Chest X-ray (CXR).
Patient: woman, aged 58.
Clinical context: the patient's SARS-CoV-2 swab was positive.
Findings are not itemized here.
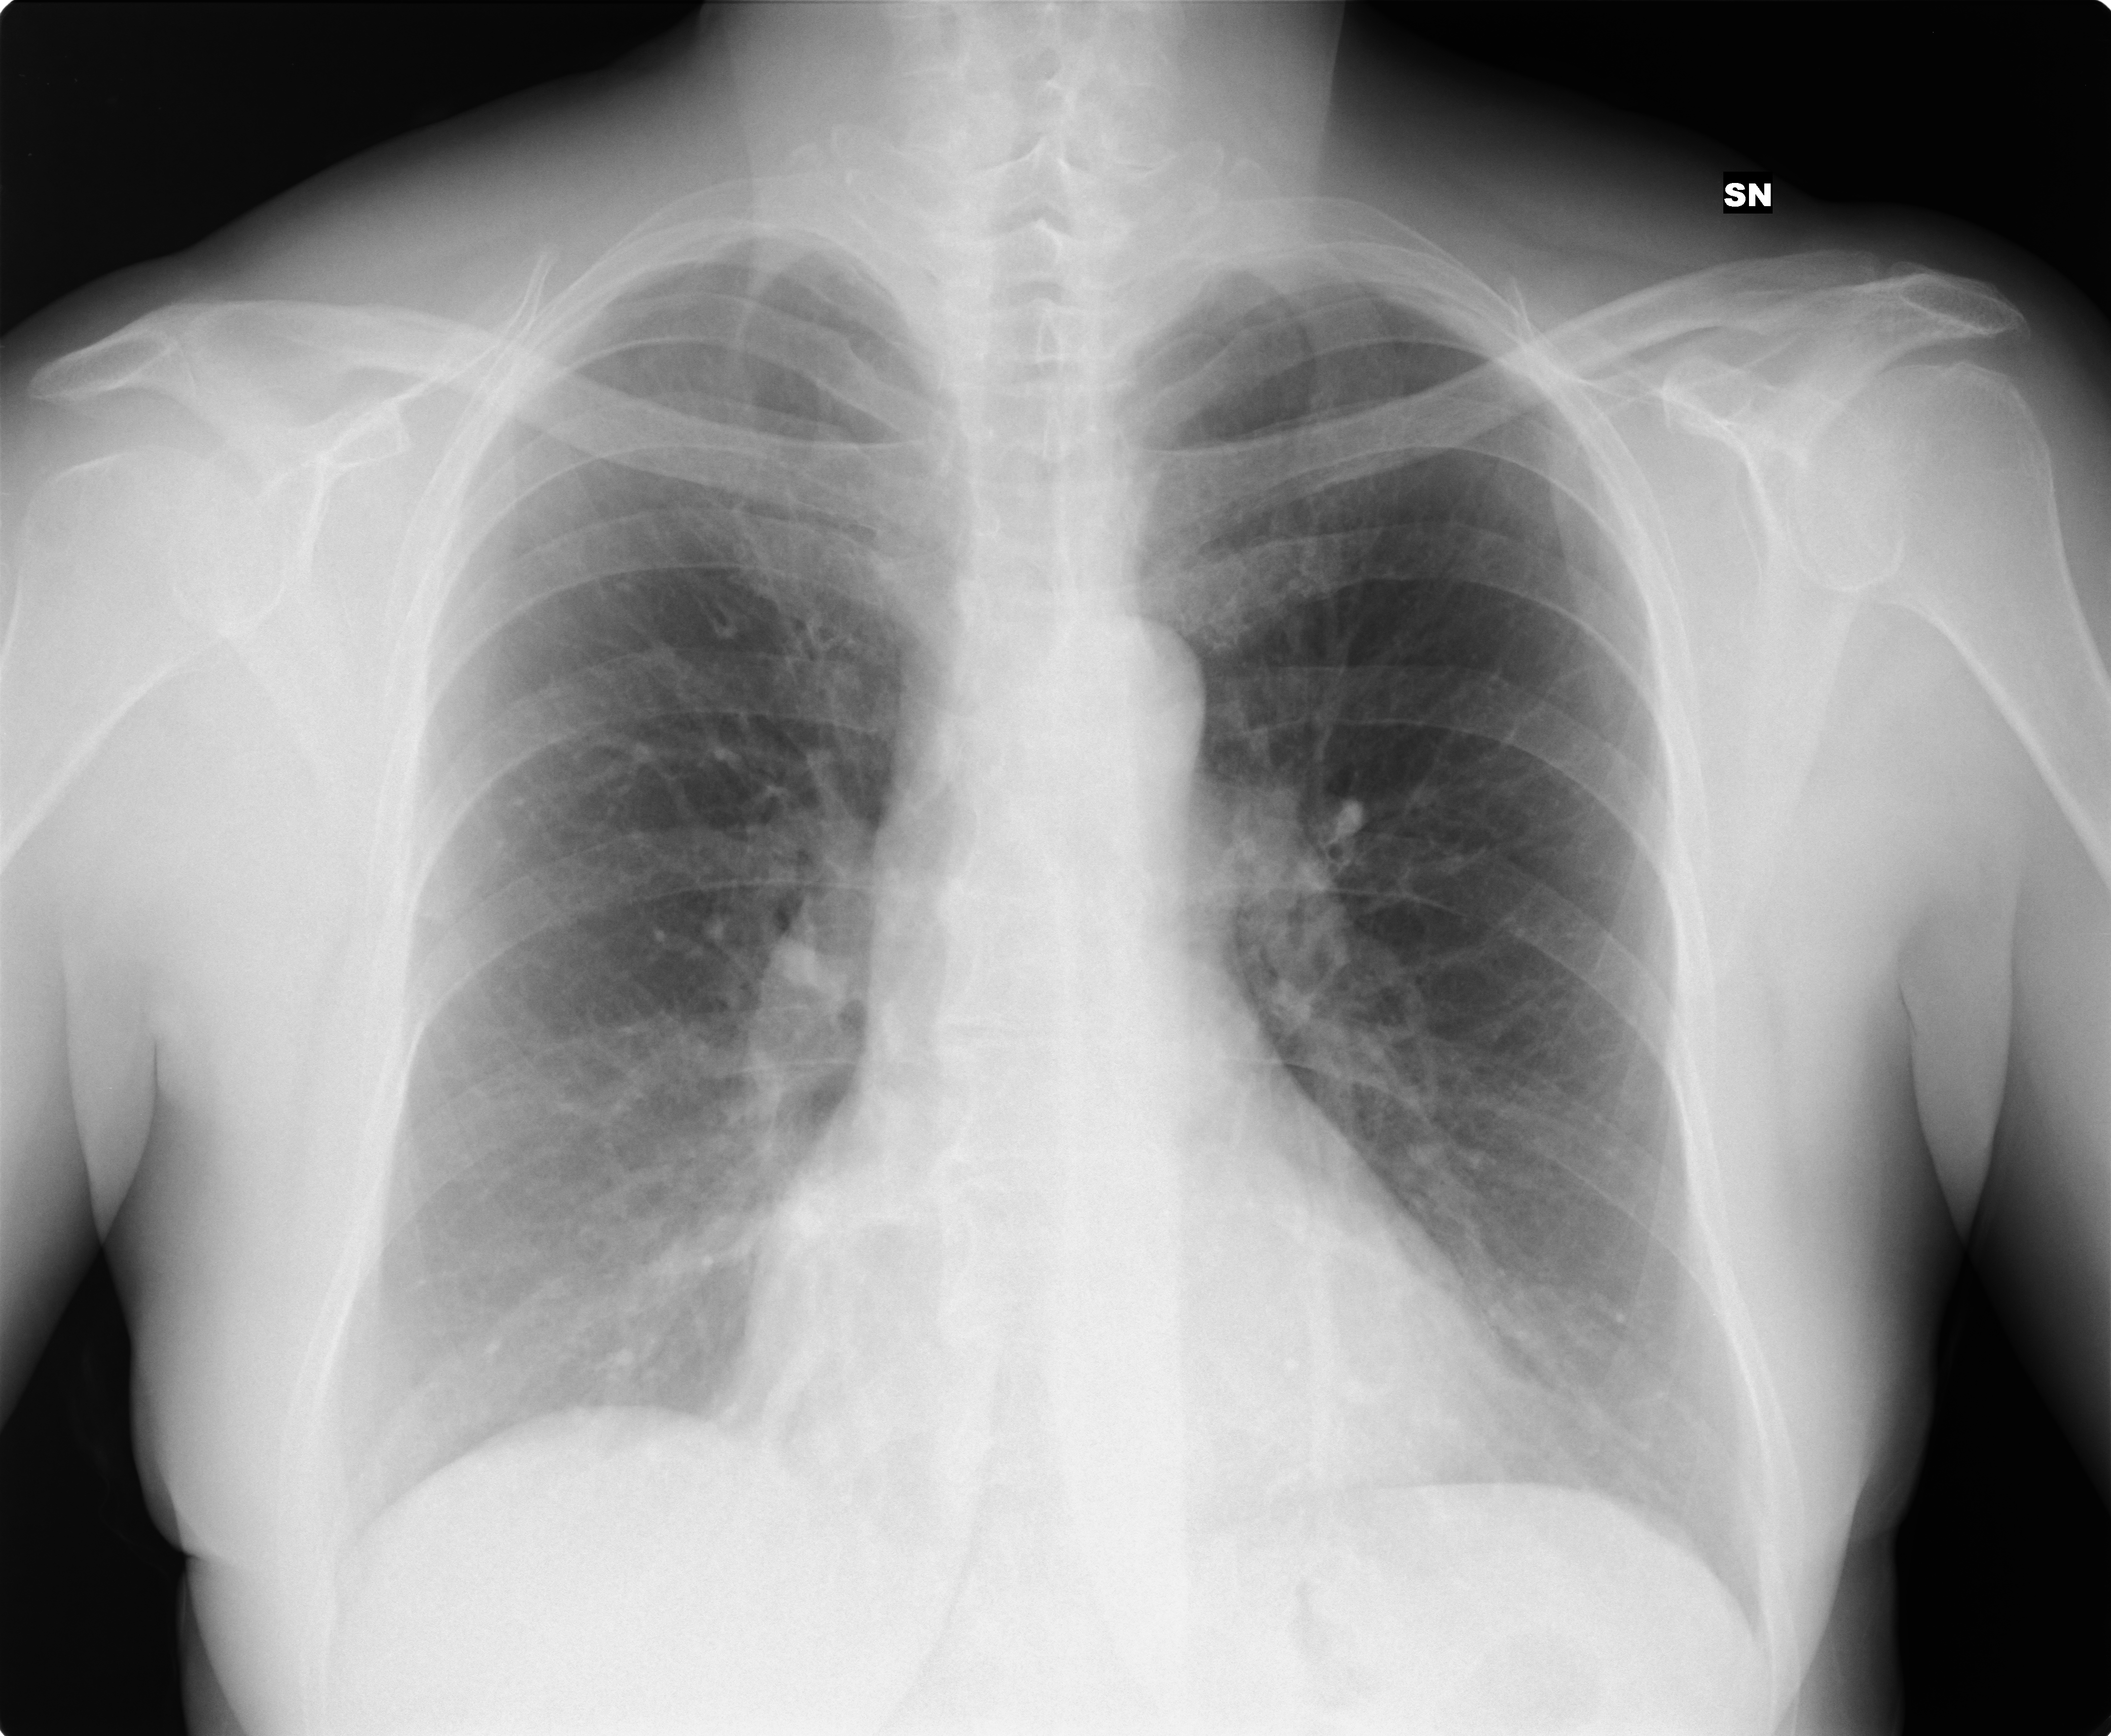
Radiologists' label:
No apparent lung abnormality.